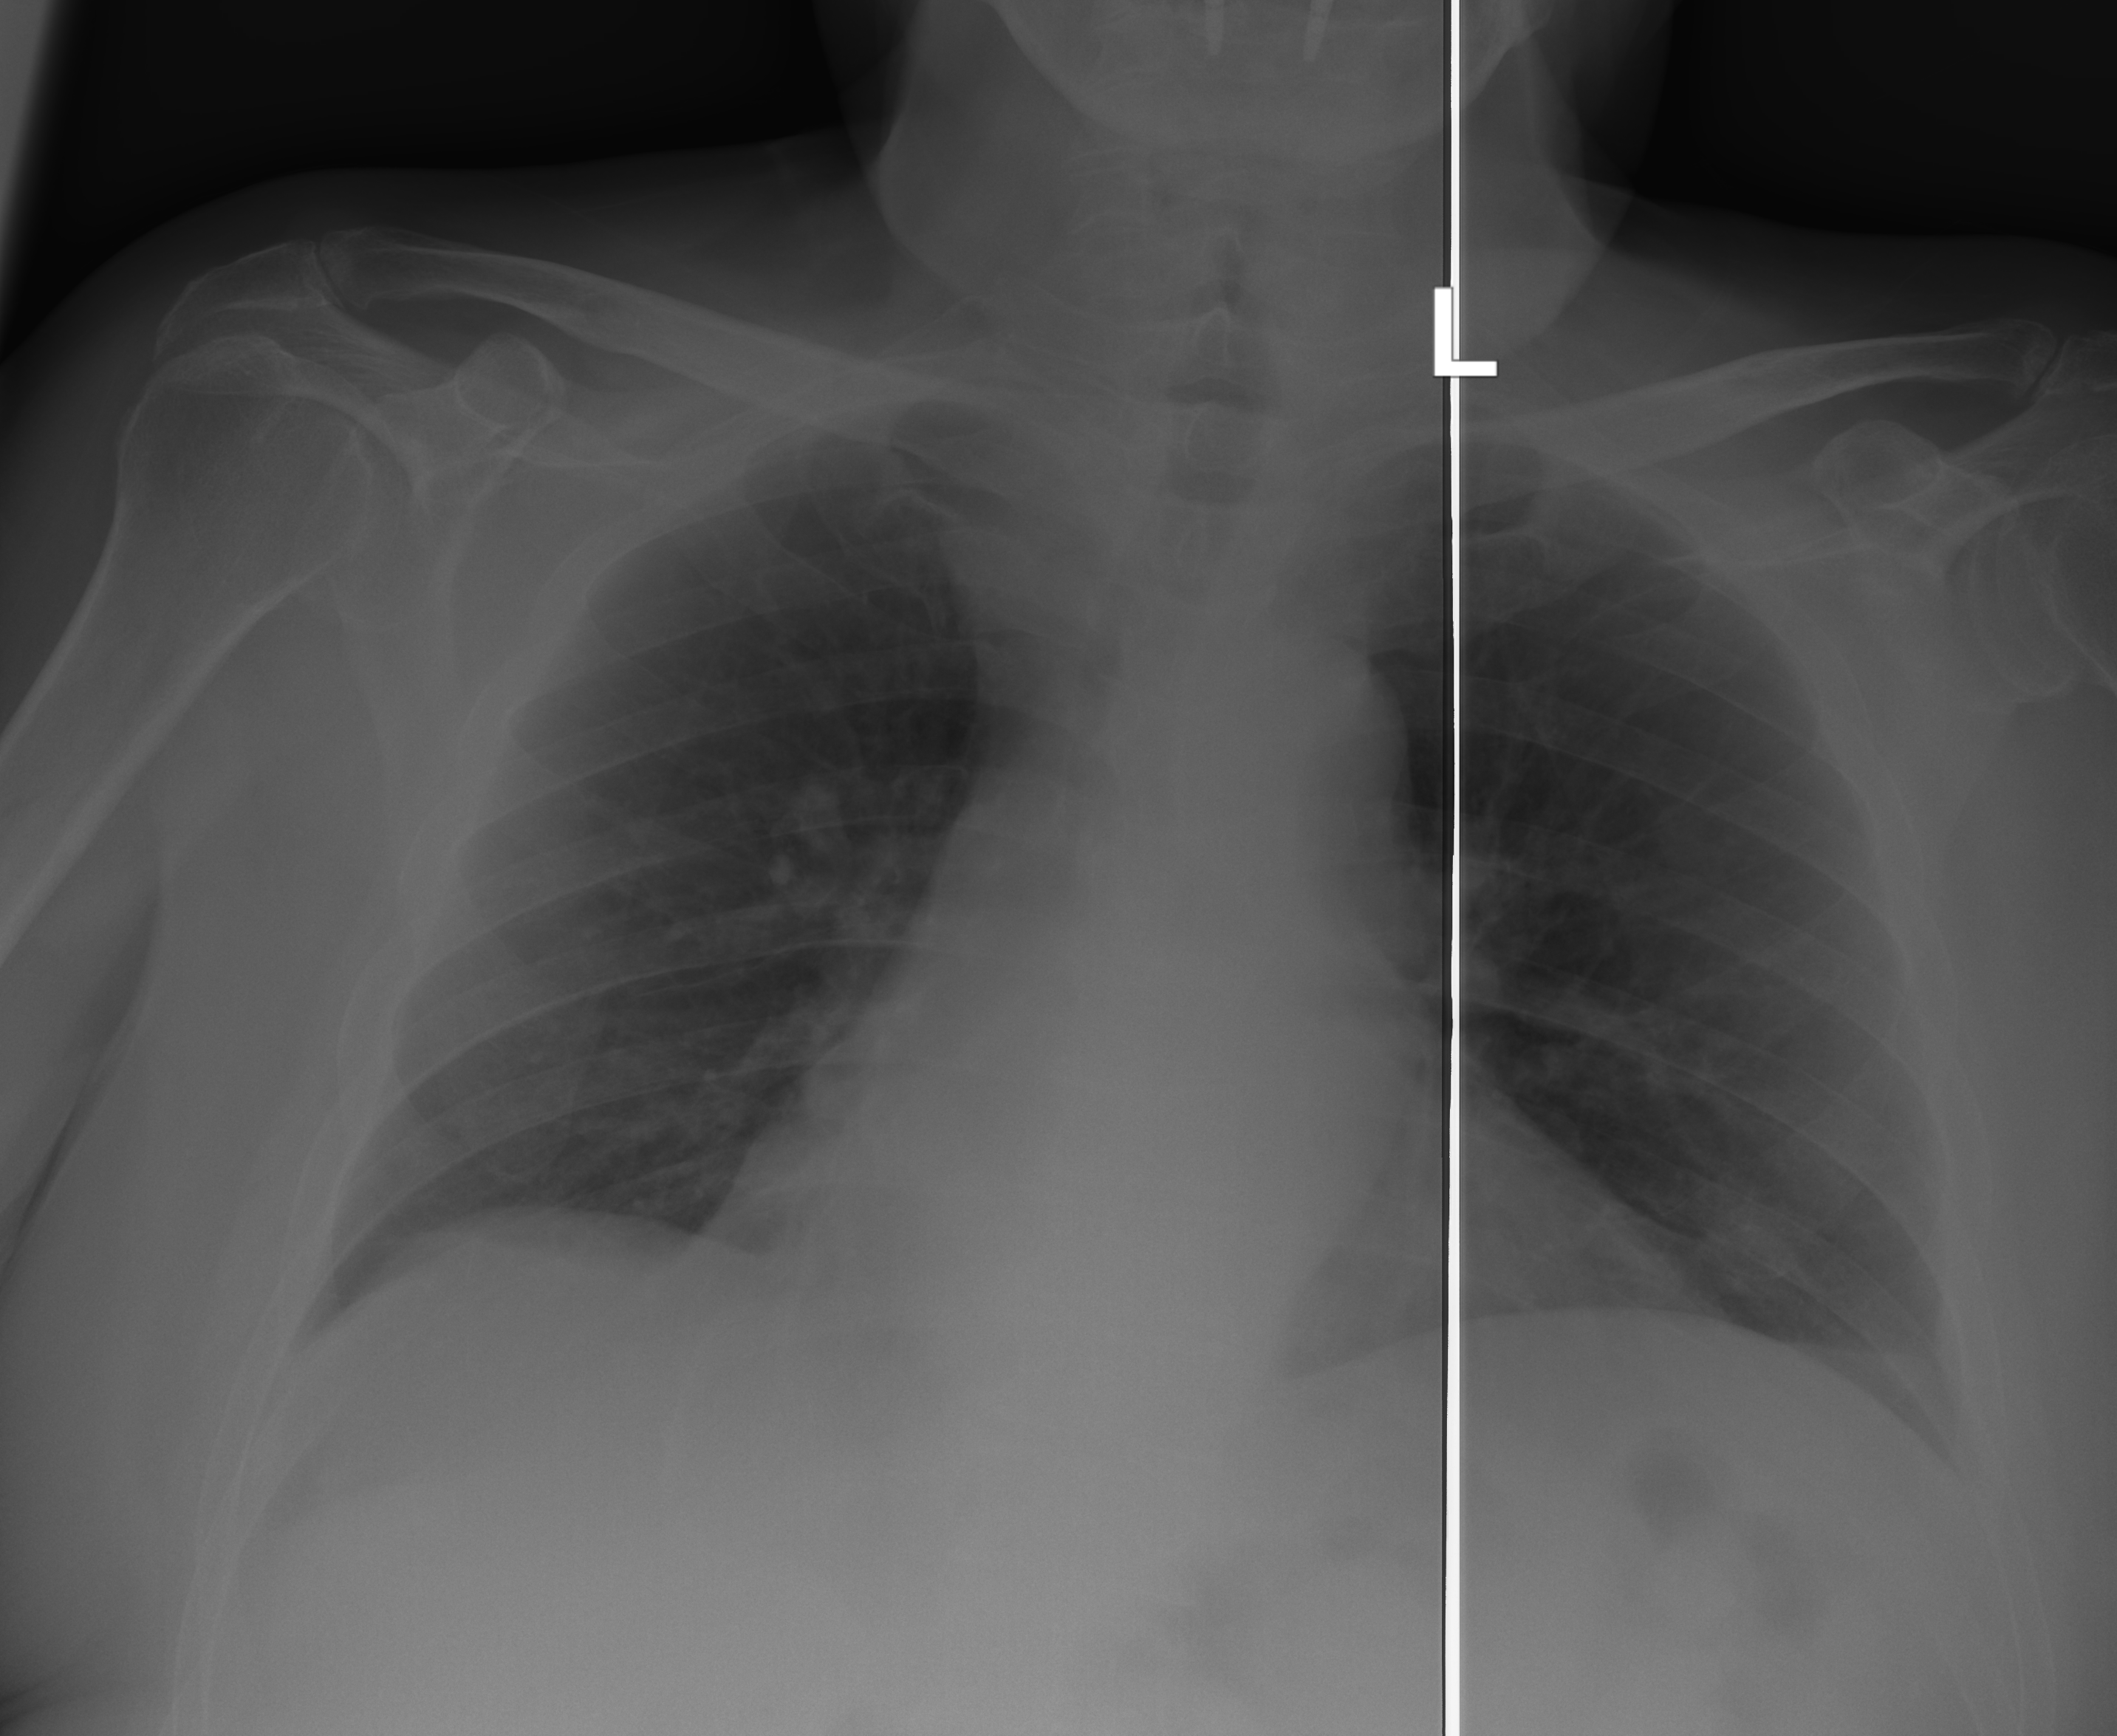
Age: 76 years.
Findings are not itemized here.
{"study": "chest radiograph", "view": "AP", "patient_sex": "male", "sars_cov_2_swab": "positive (virus detected)", "finding_label": "abnormal (finding recorded)"}